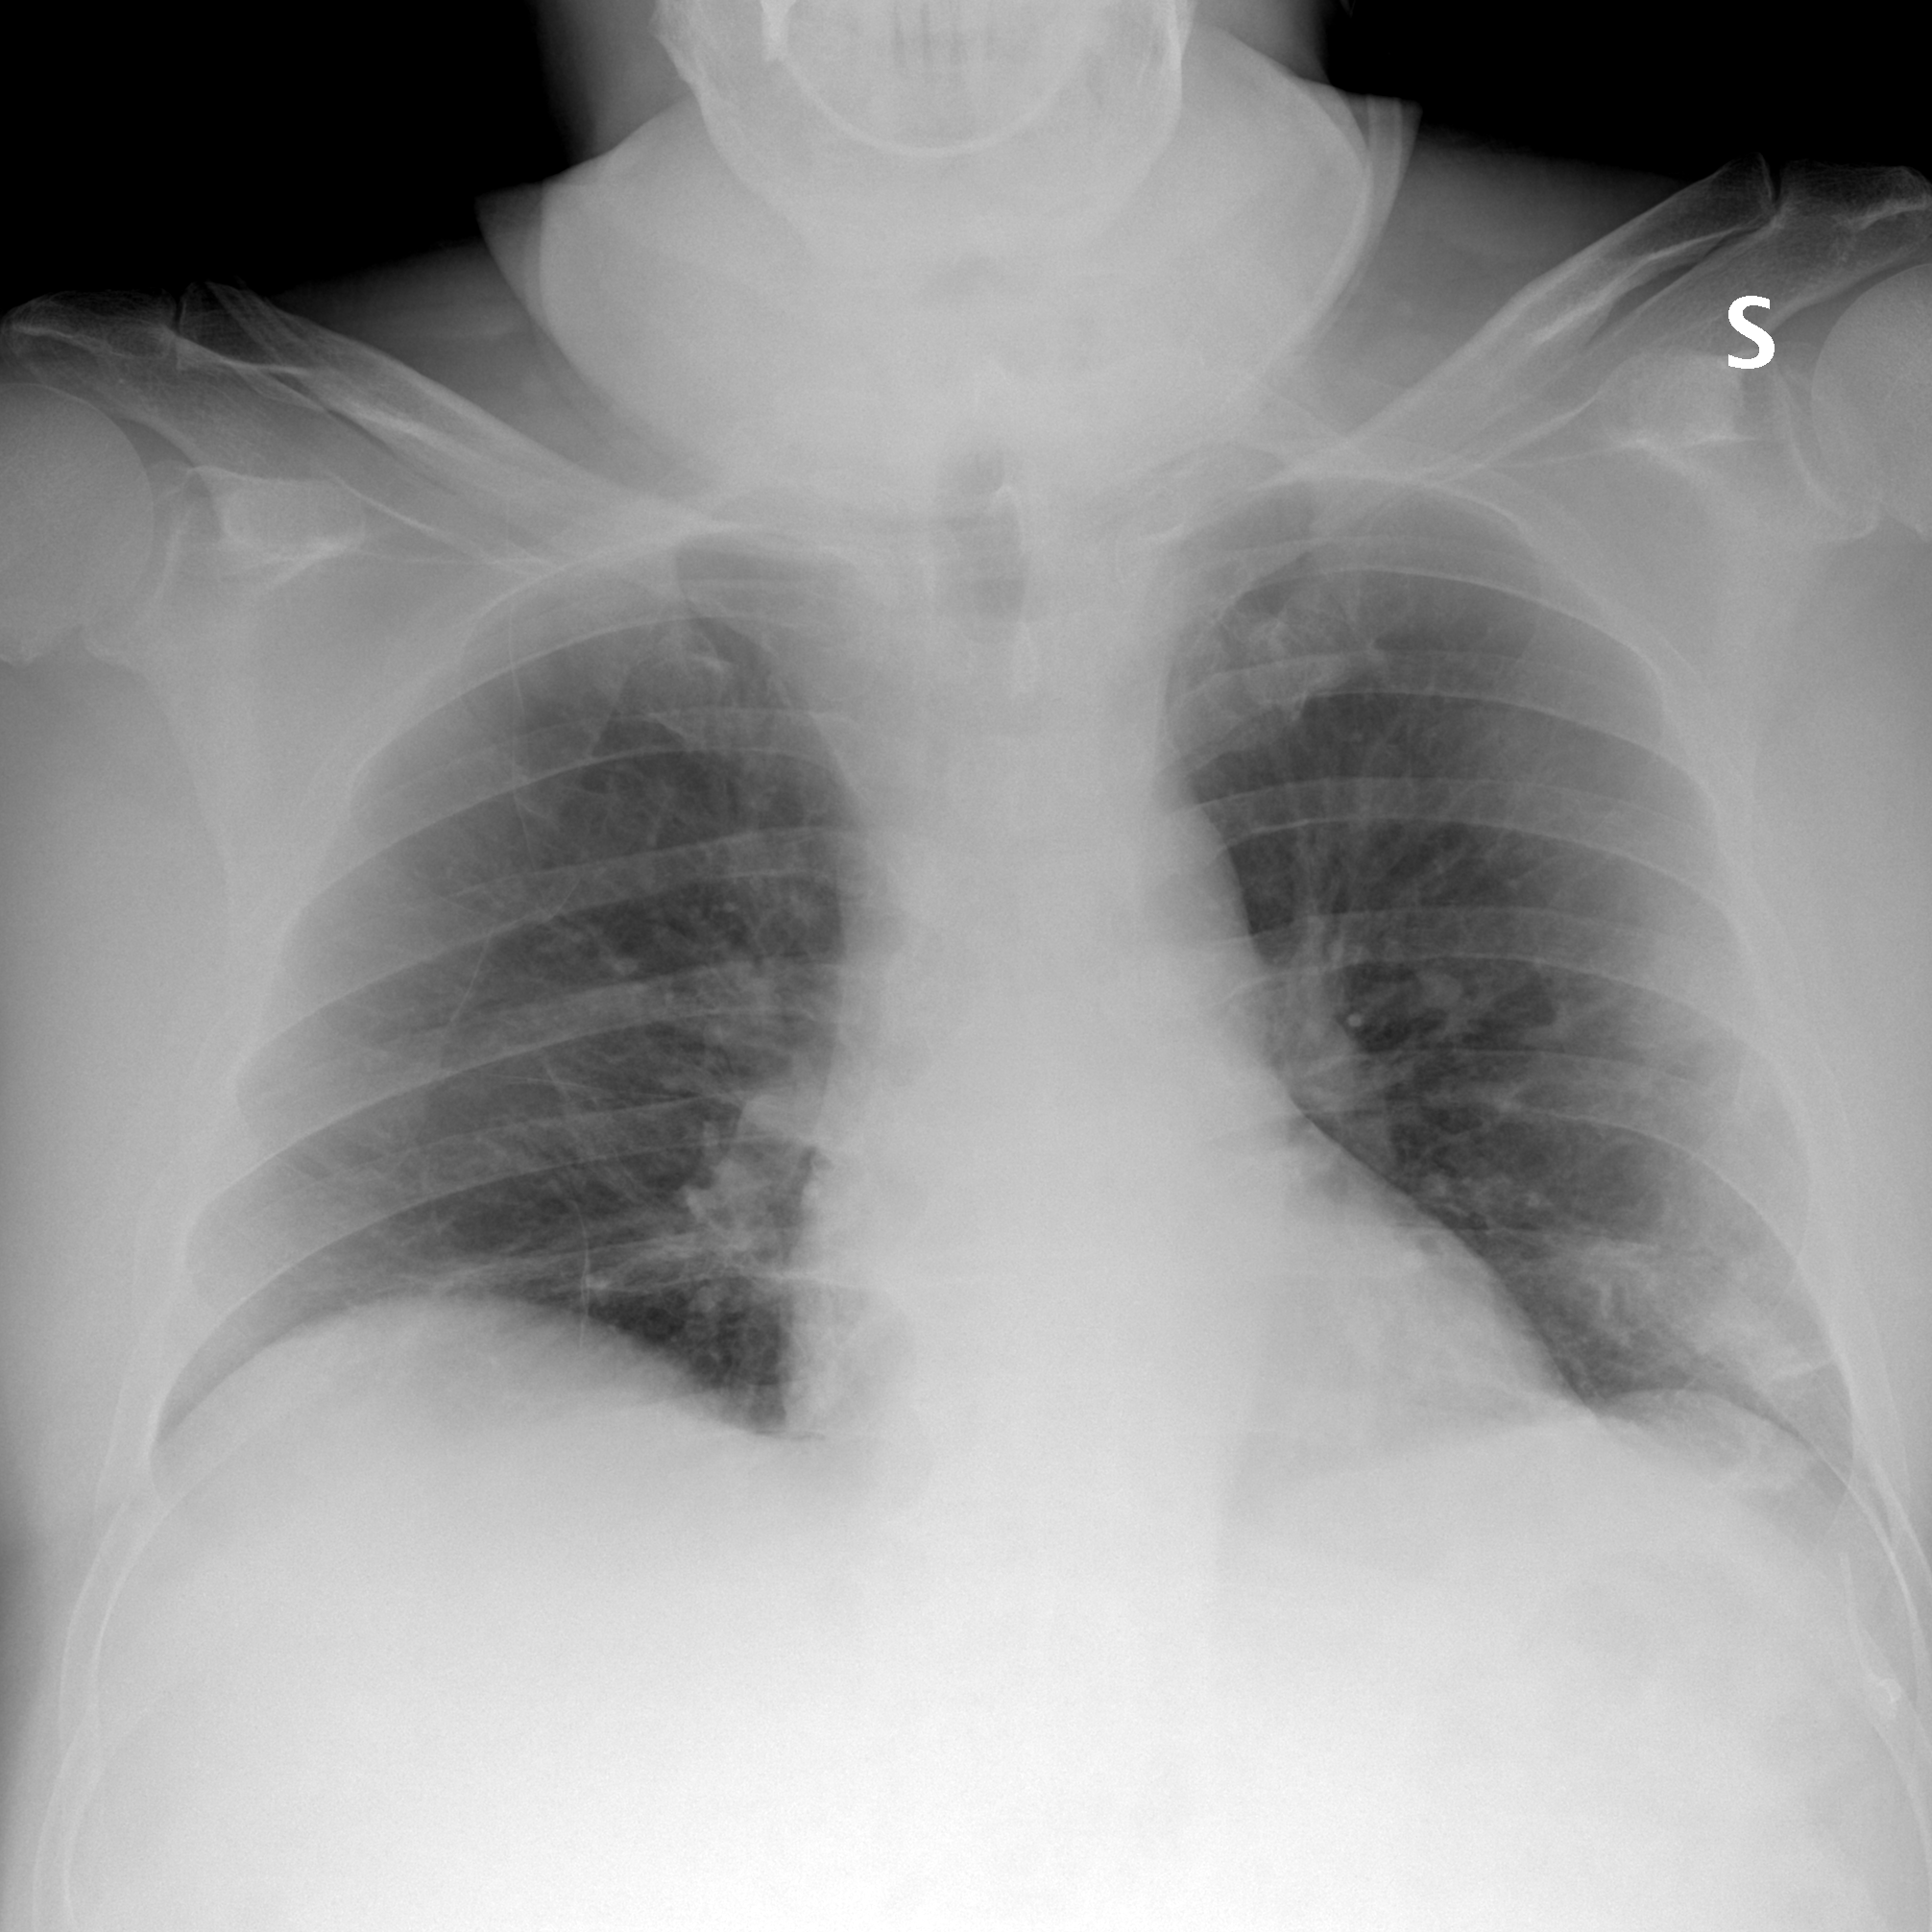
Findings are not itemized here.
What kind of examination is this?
This is a chest radiograph in the AP (anteroposterior) projection.
The patient's COVID-19 swab test came back positive.